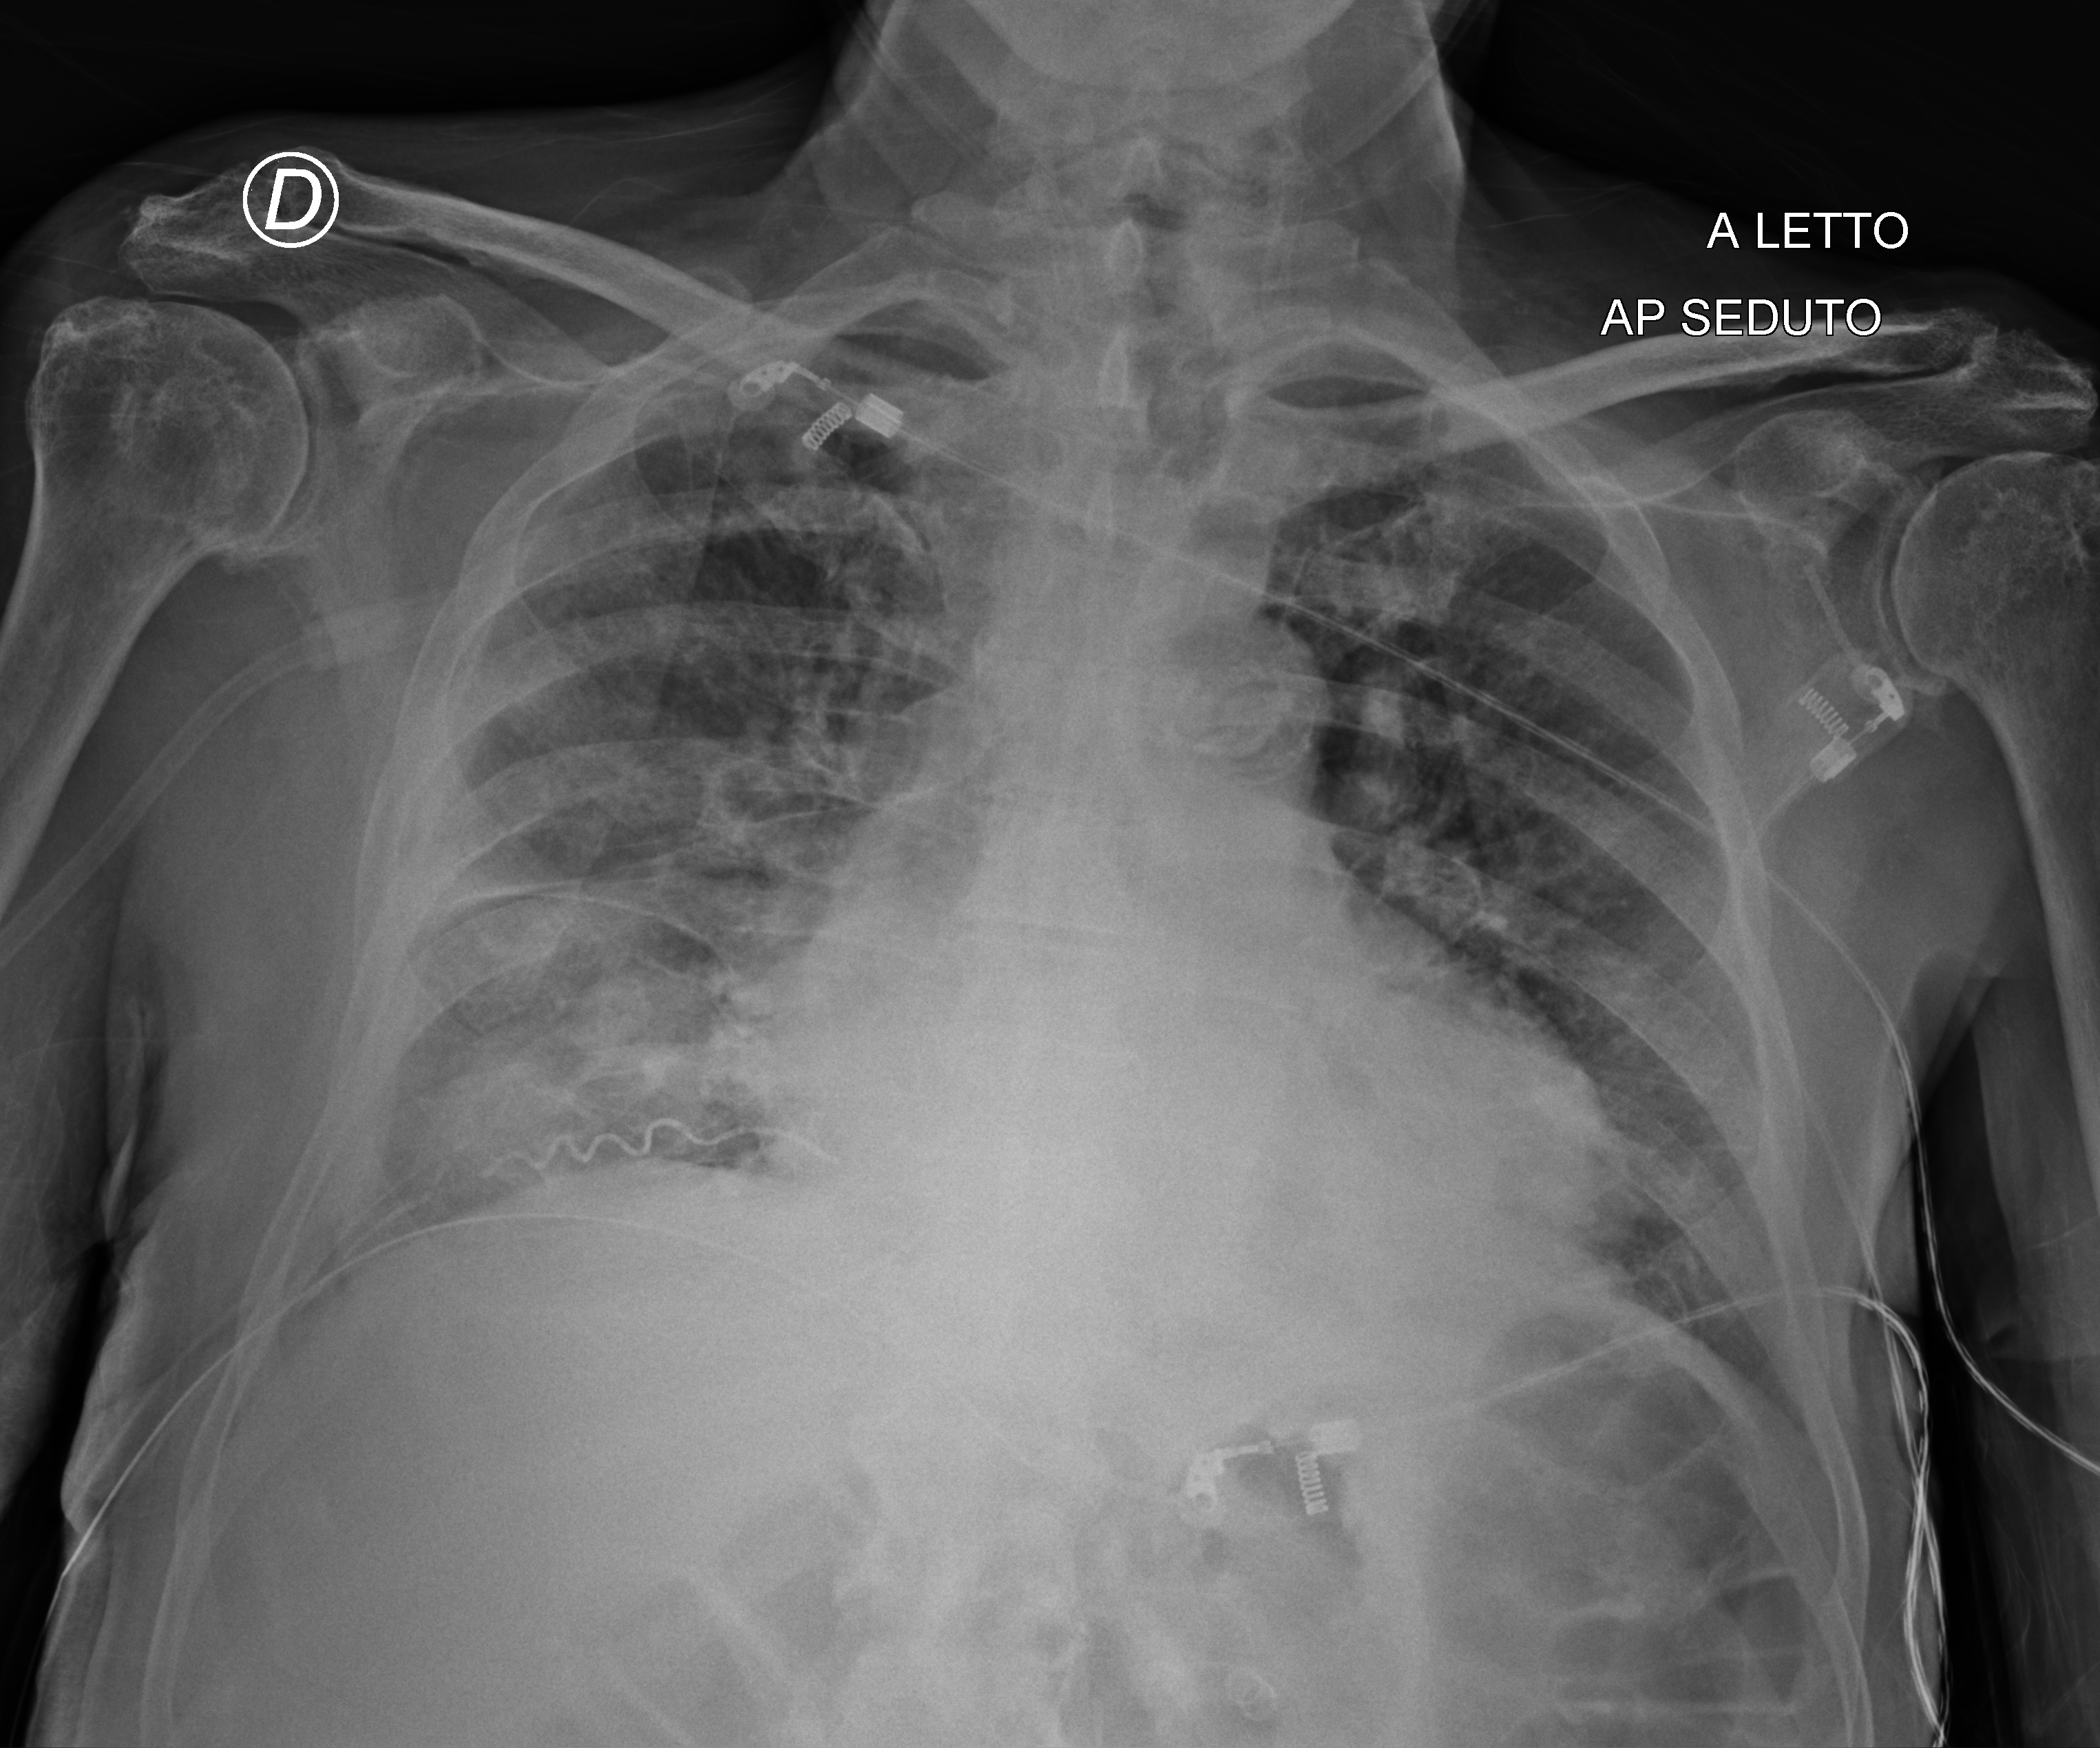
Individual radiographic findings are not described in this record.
{
  "study": "CXR",
  "view": "AP",
  "sars_cov_2_swab": "negative",
  "finding_label": "radiological finding recorded"
}